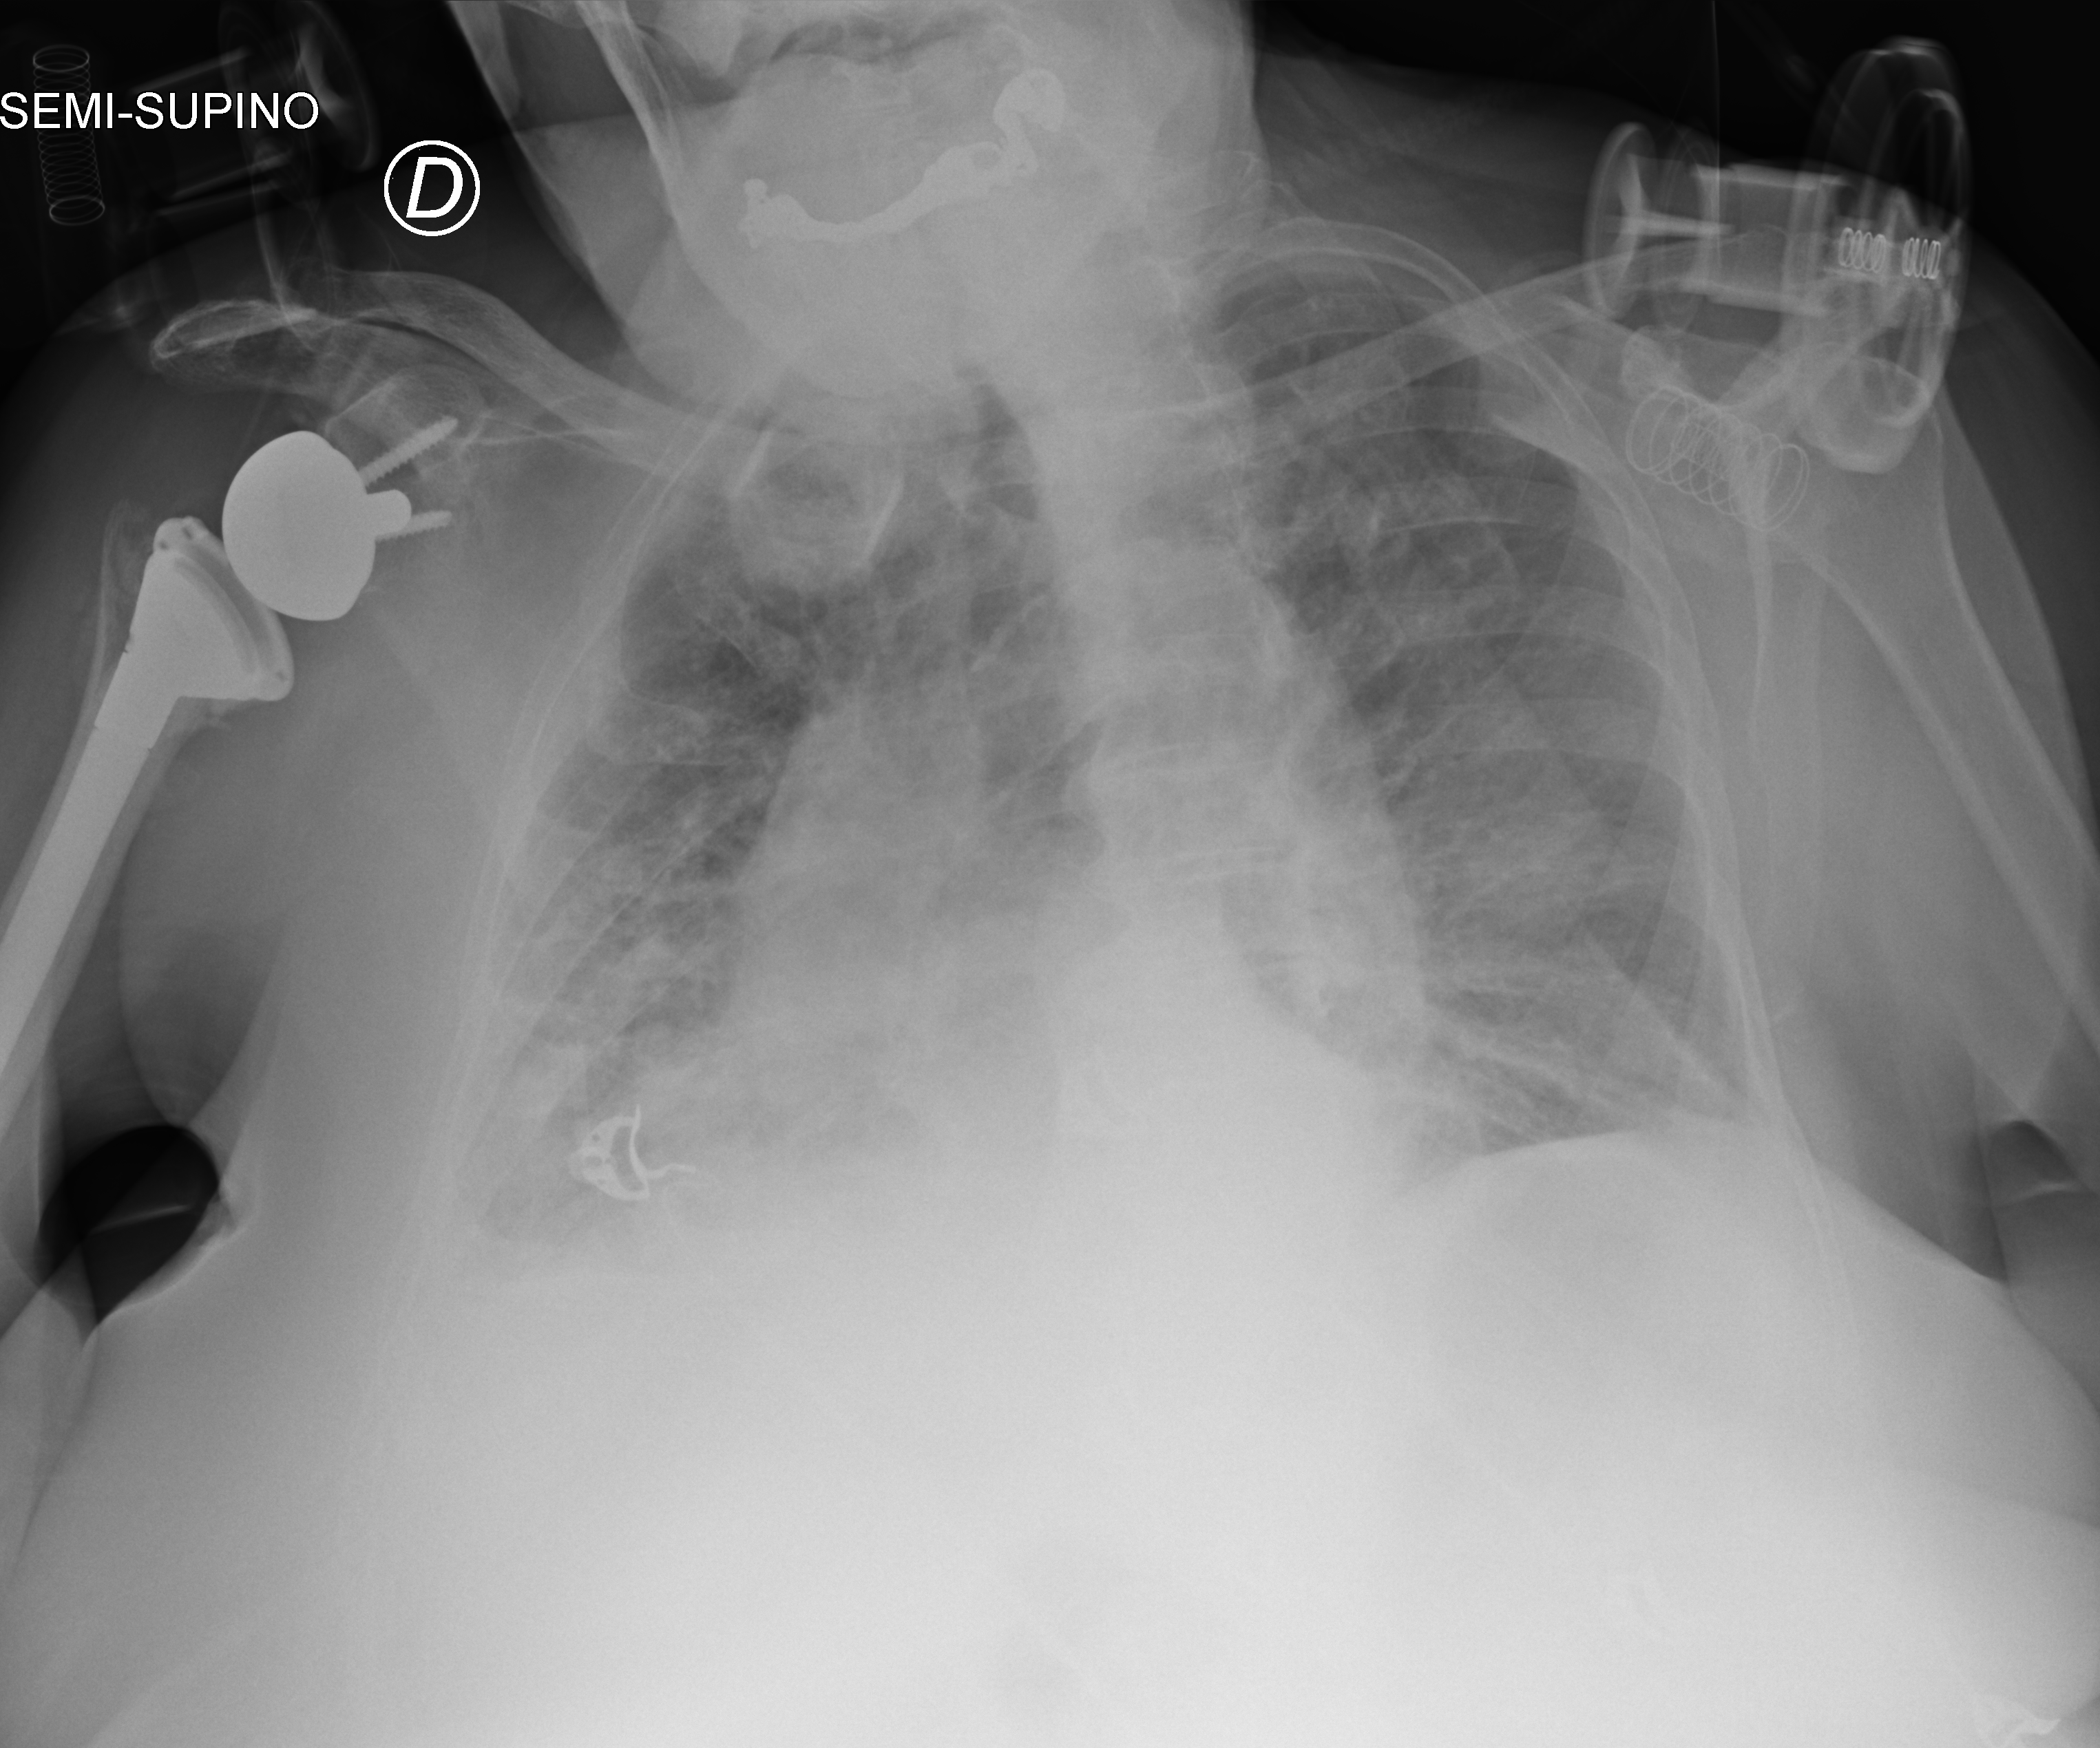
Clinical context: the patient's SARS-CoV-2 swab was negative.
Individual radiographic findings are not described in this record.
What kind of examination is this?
Chest radiograph, anteroposterior (AP) view.
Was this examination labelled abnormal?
Yes. A radiological abnormality was recorded.